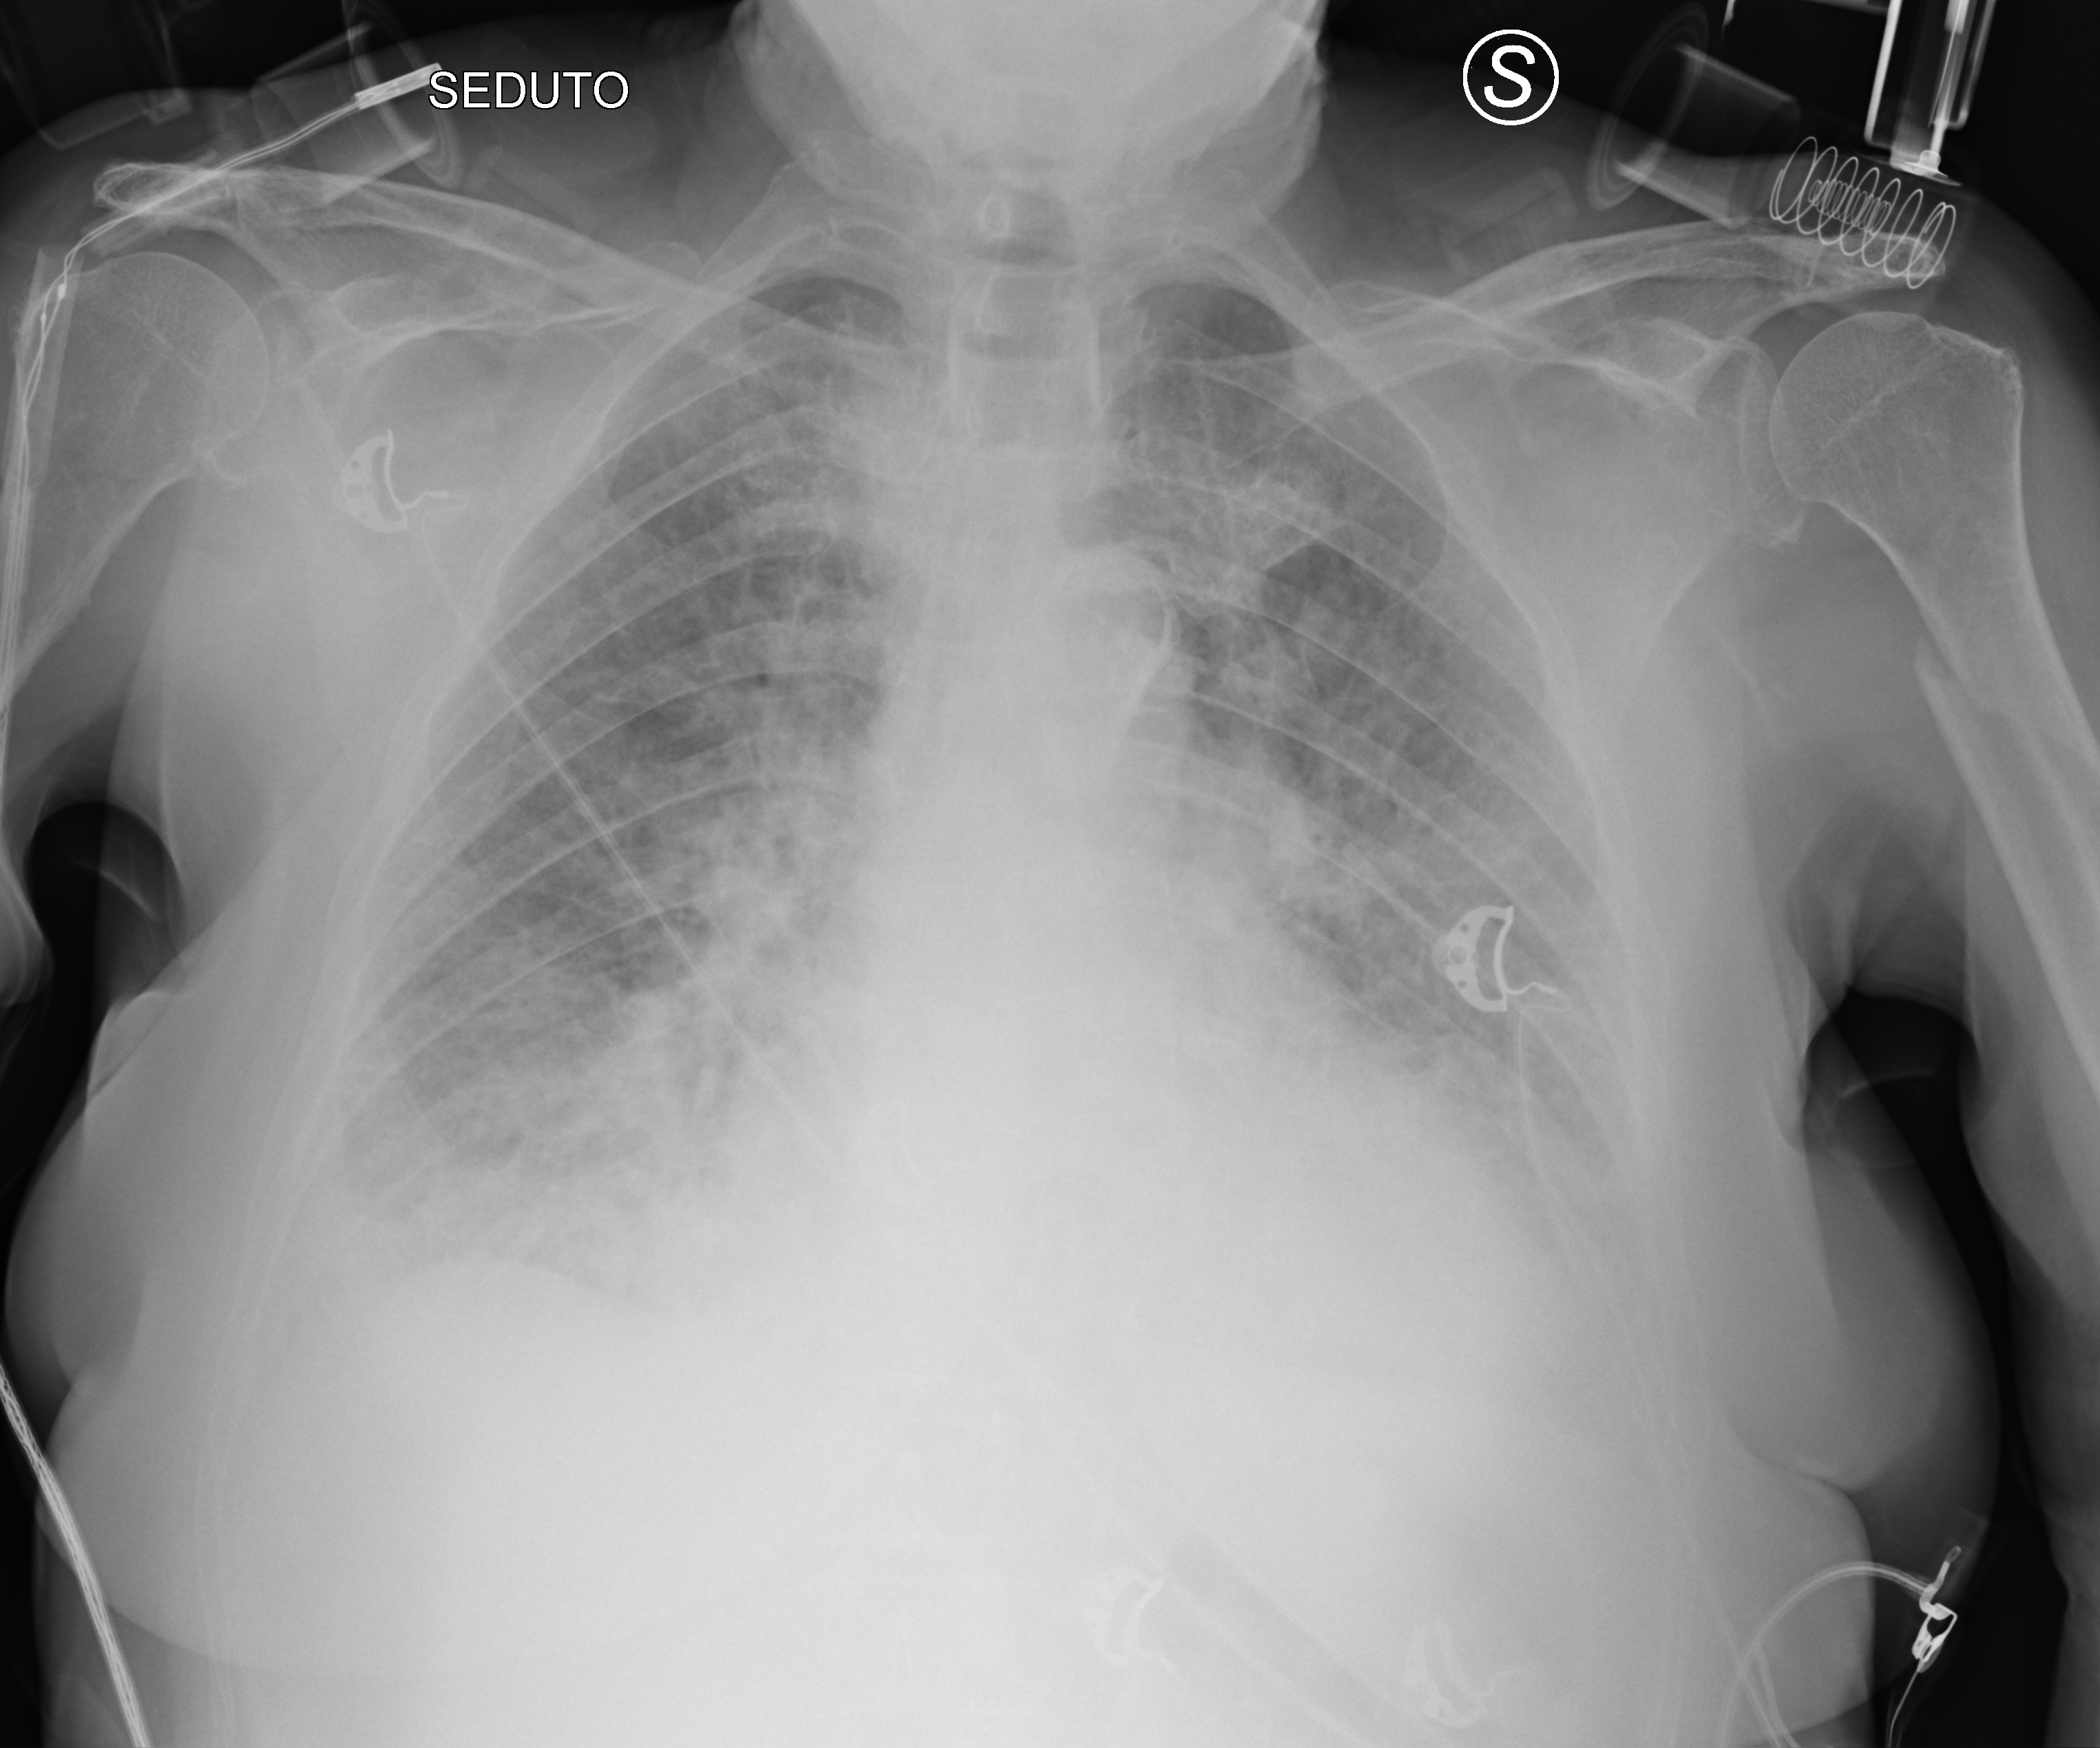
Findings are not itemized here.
Chest radiograph, AP view.
Laboratory testing of a nasopharyngeal swab was negative for SARS-CoV-2.
A radiological abnormality was recorded.